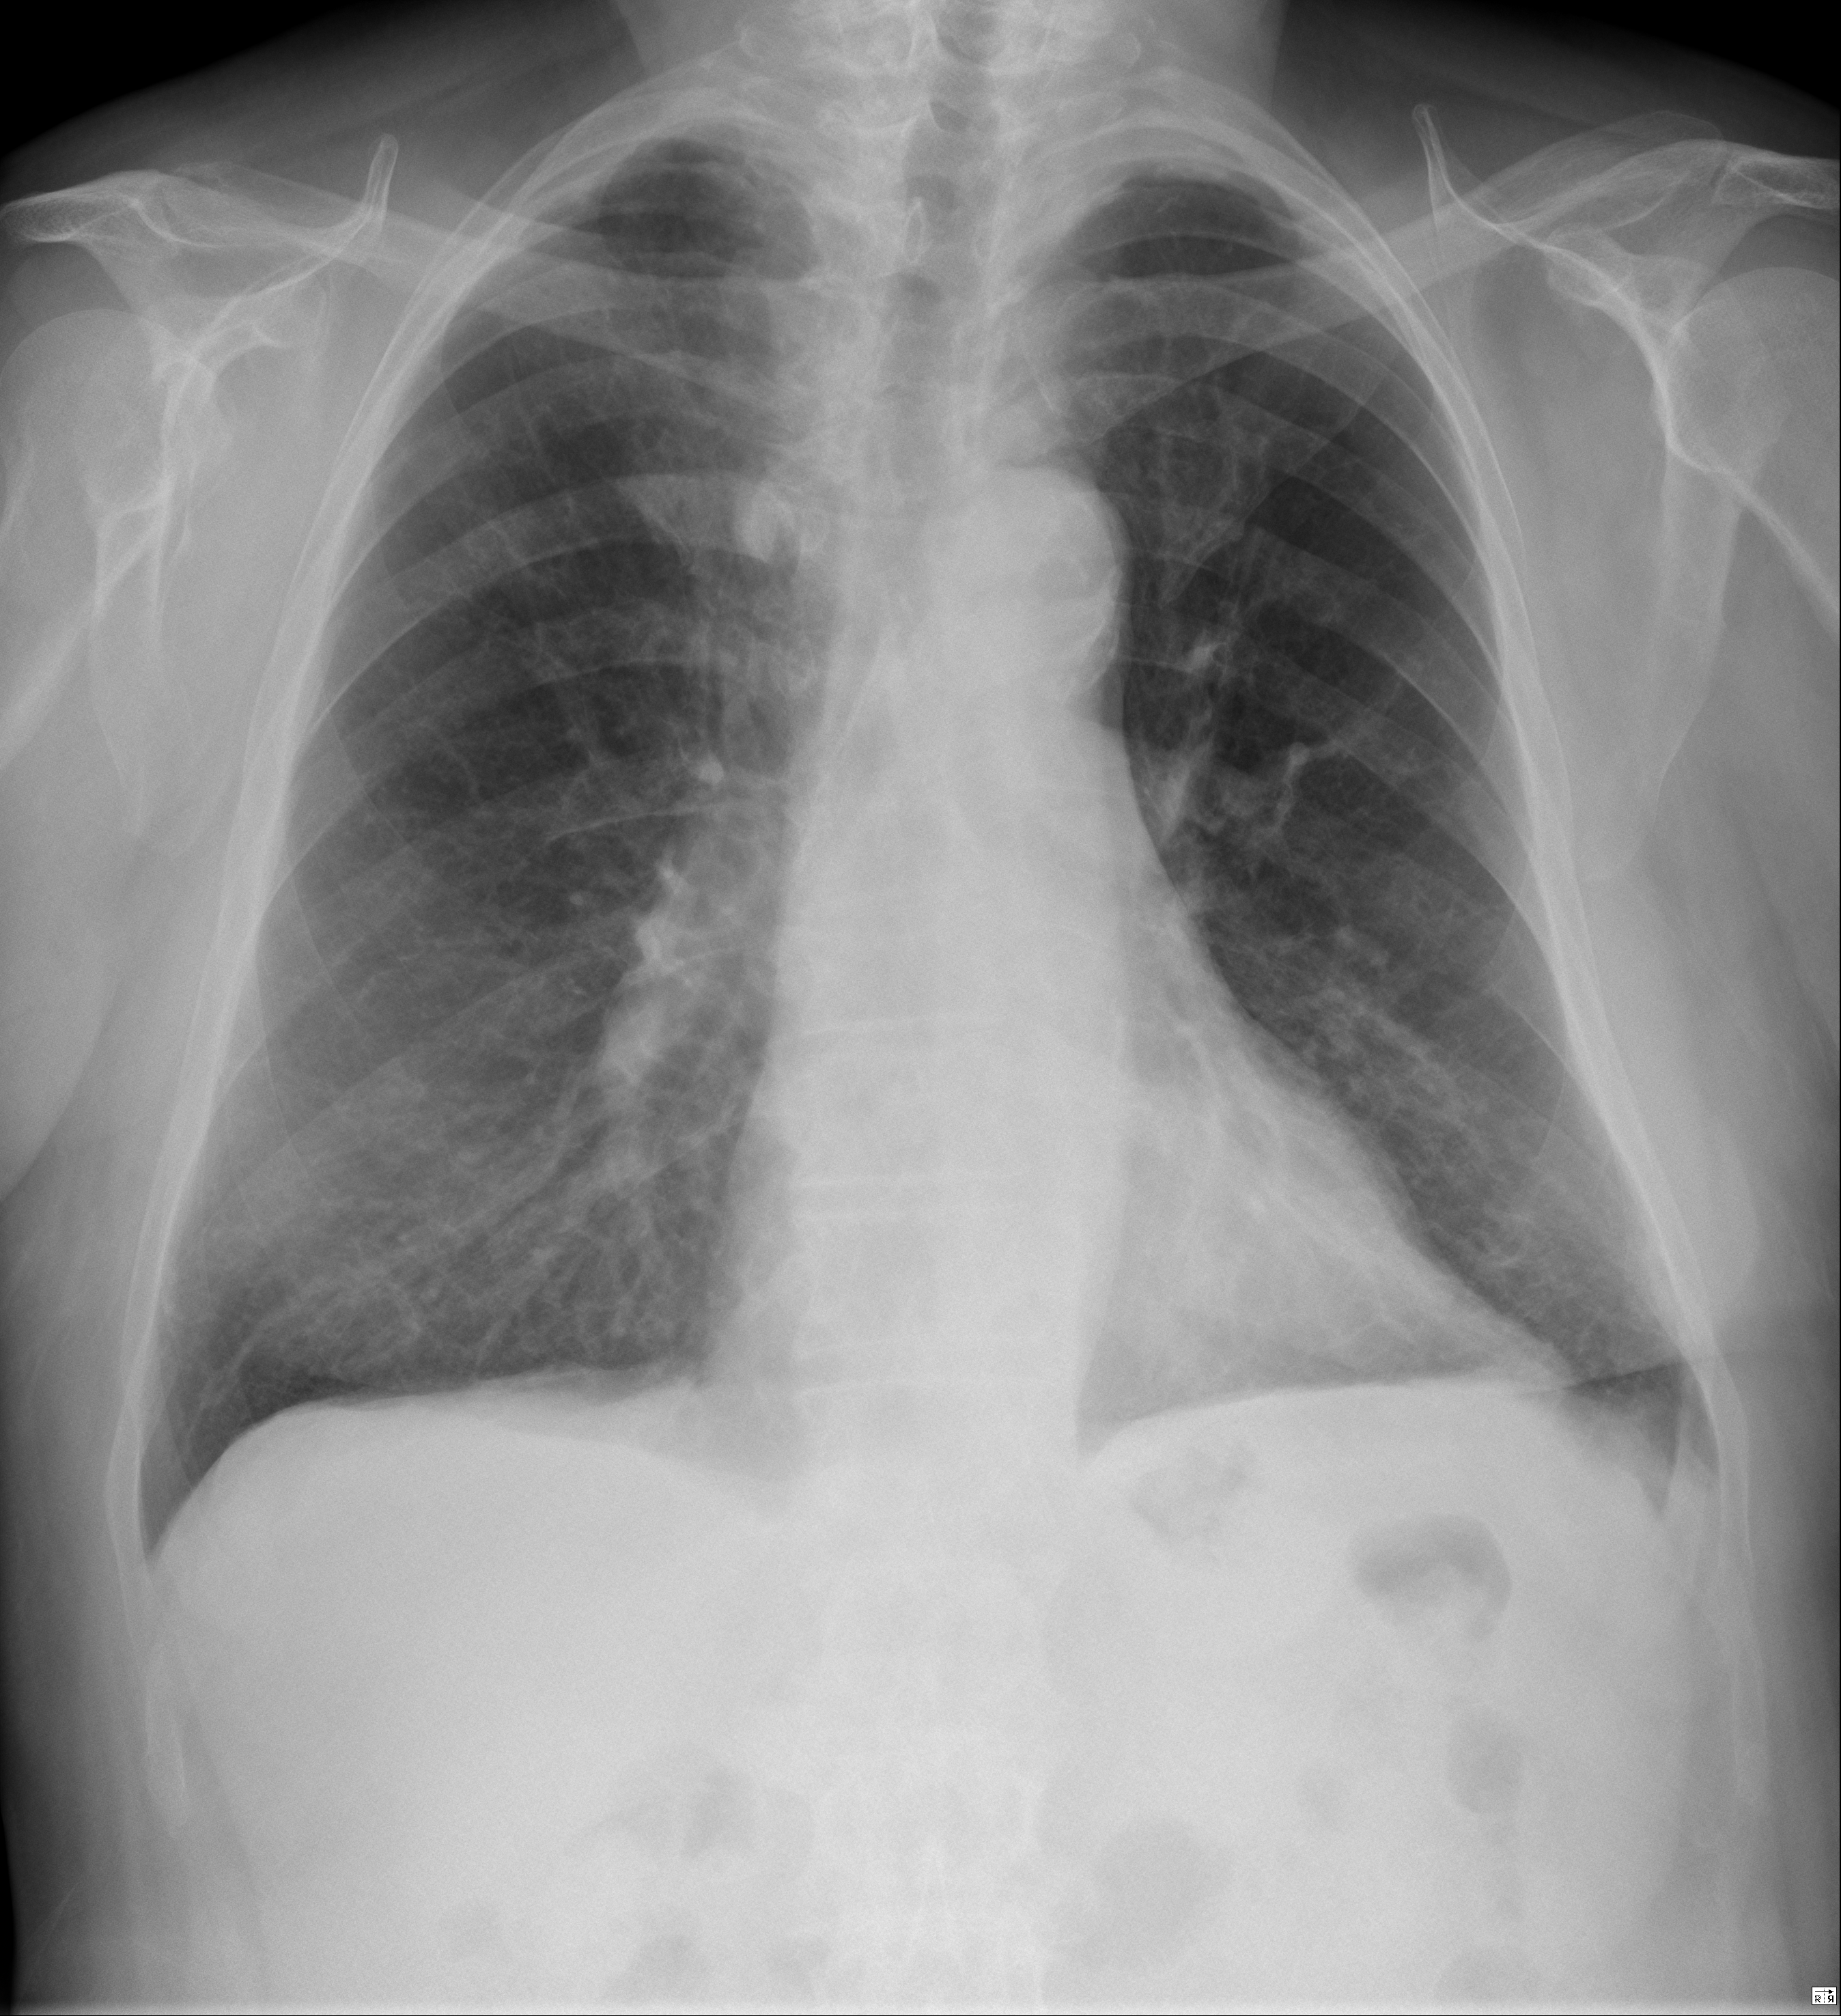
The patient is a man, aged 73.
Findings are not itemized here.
Chest radiograph, posteroanterior (PA) view.
A nasopharyngeal swab did not detect SARS-CoV-2 in this patient.